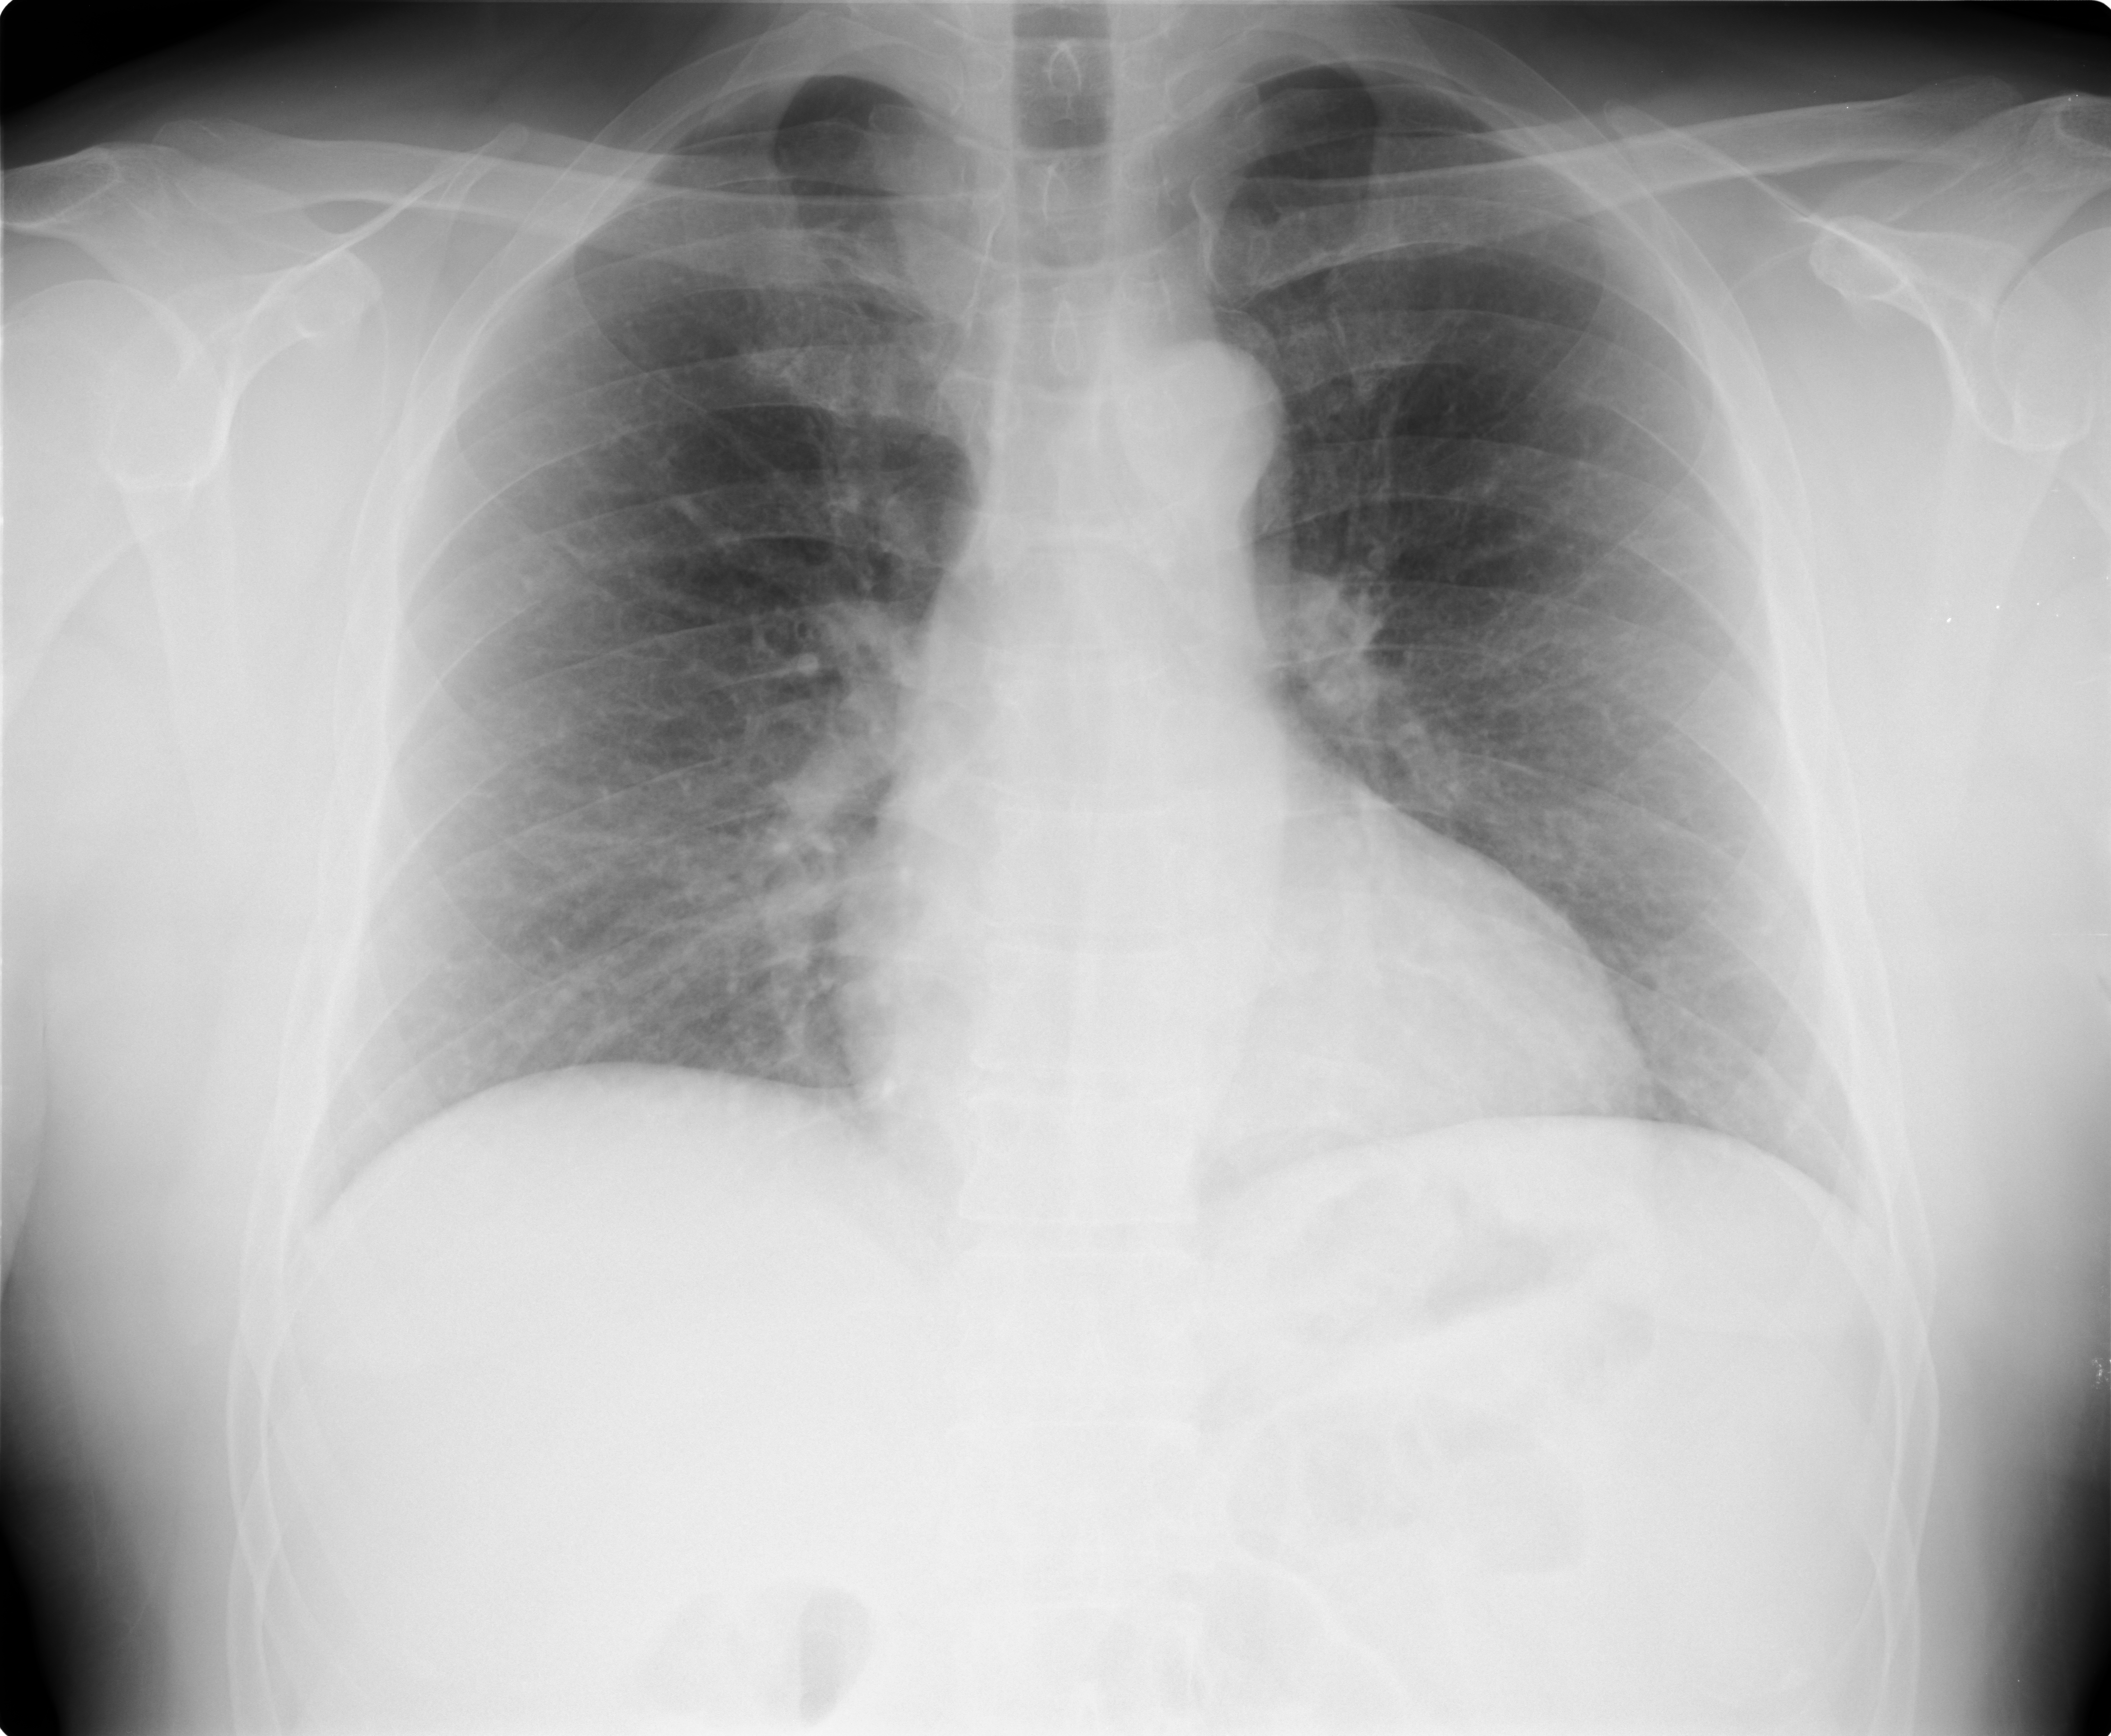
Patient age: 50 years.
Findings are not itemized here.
Examination: chest X-ray
Sex: male
COVID-19 swab: negative (virus not detected)
Radiologist review: no apparent lung finding recorded